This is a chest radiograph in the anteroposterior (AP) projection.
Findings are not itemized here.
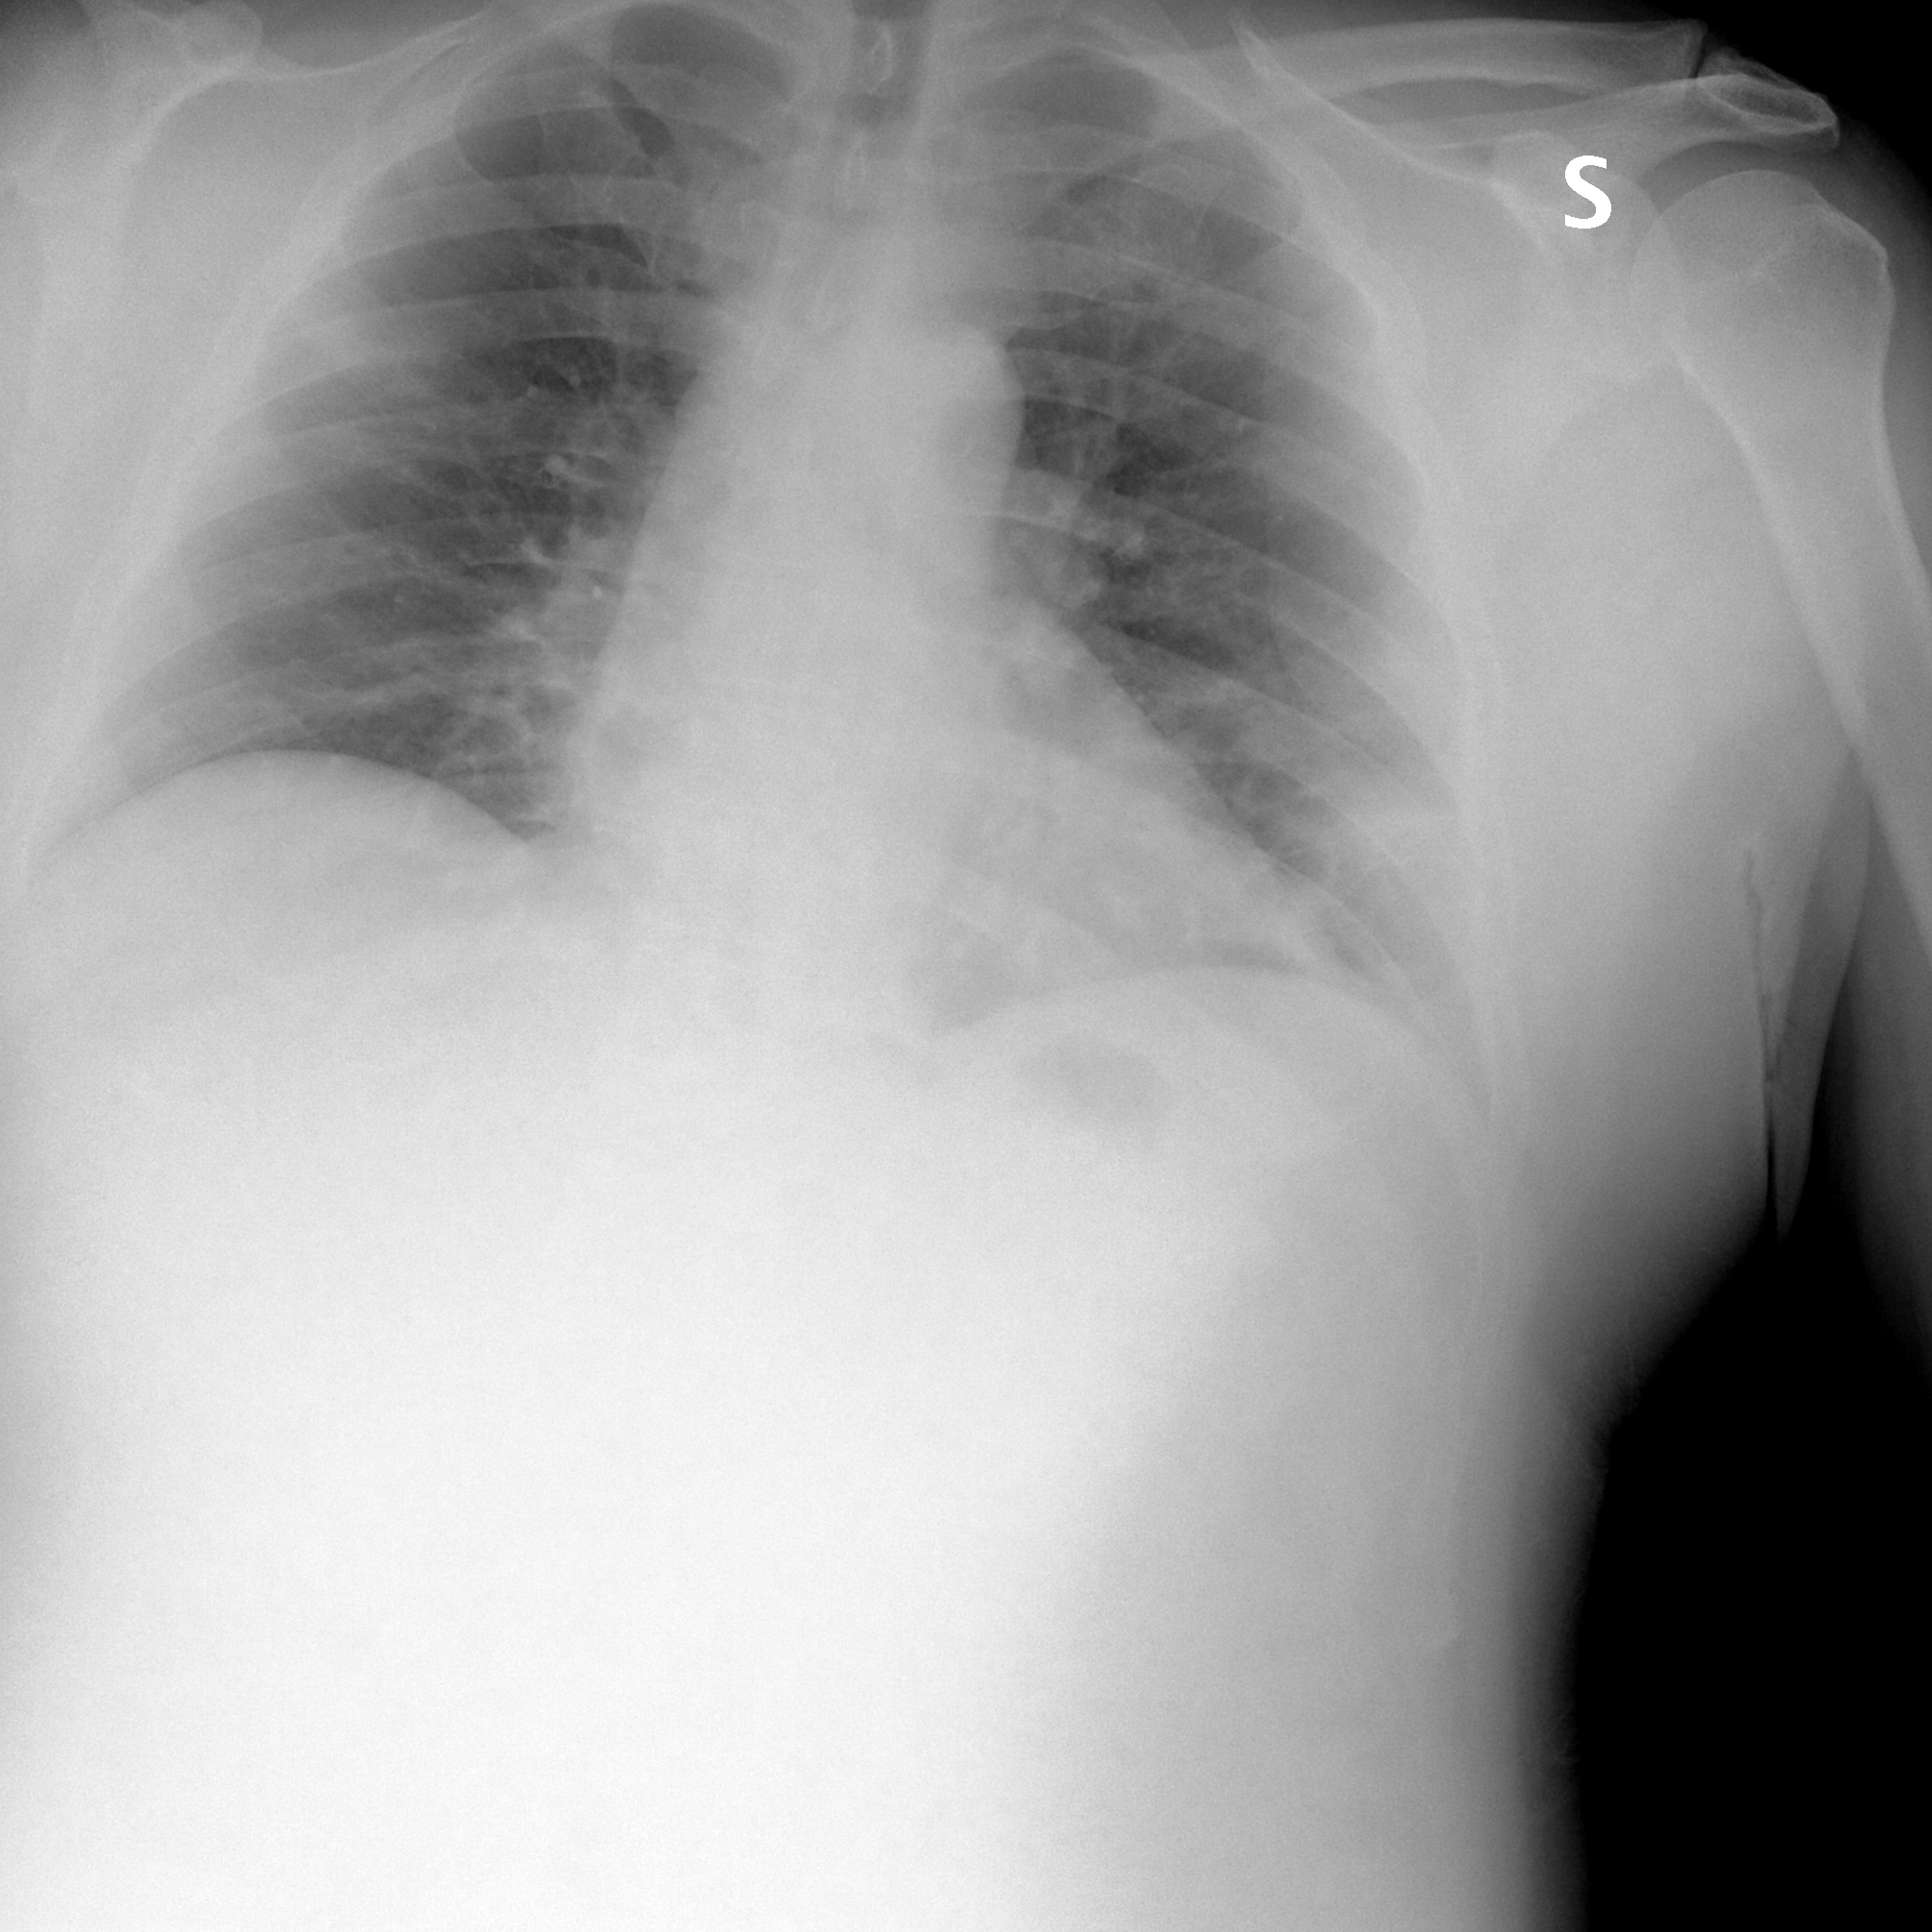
The patient's COVID-19 swab test came back positive.